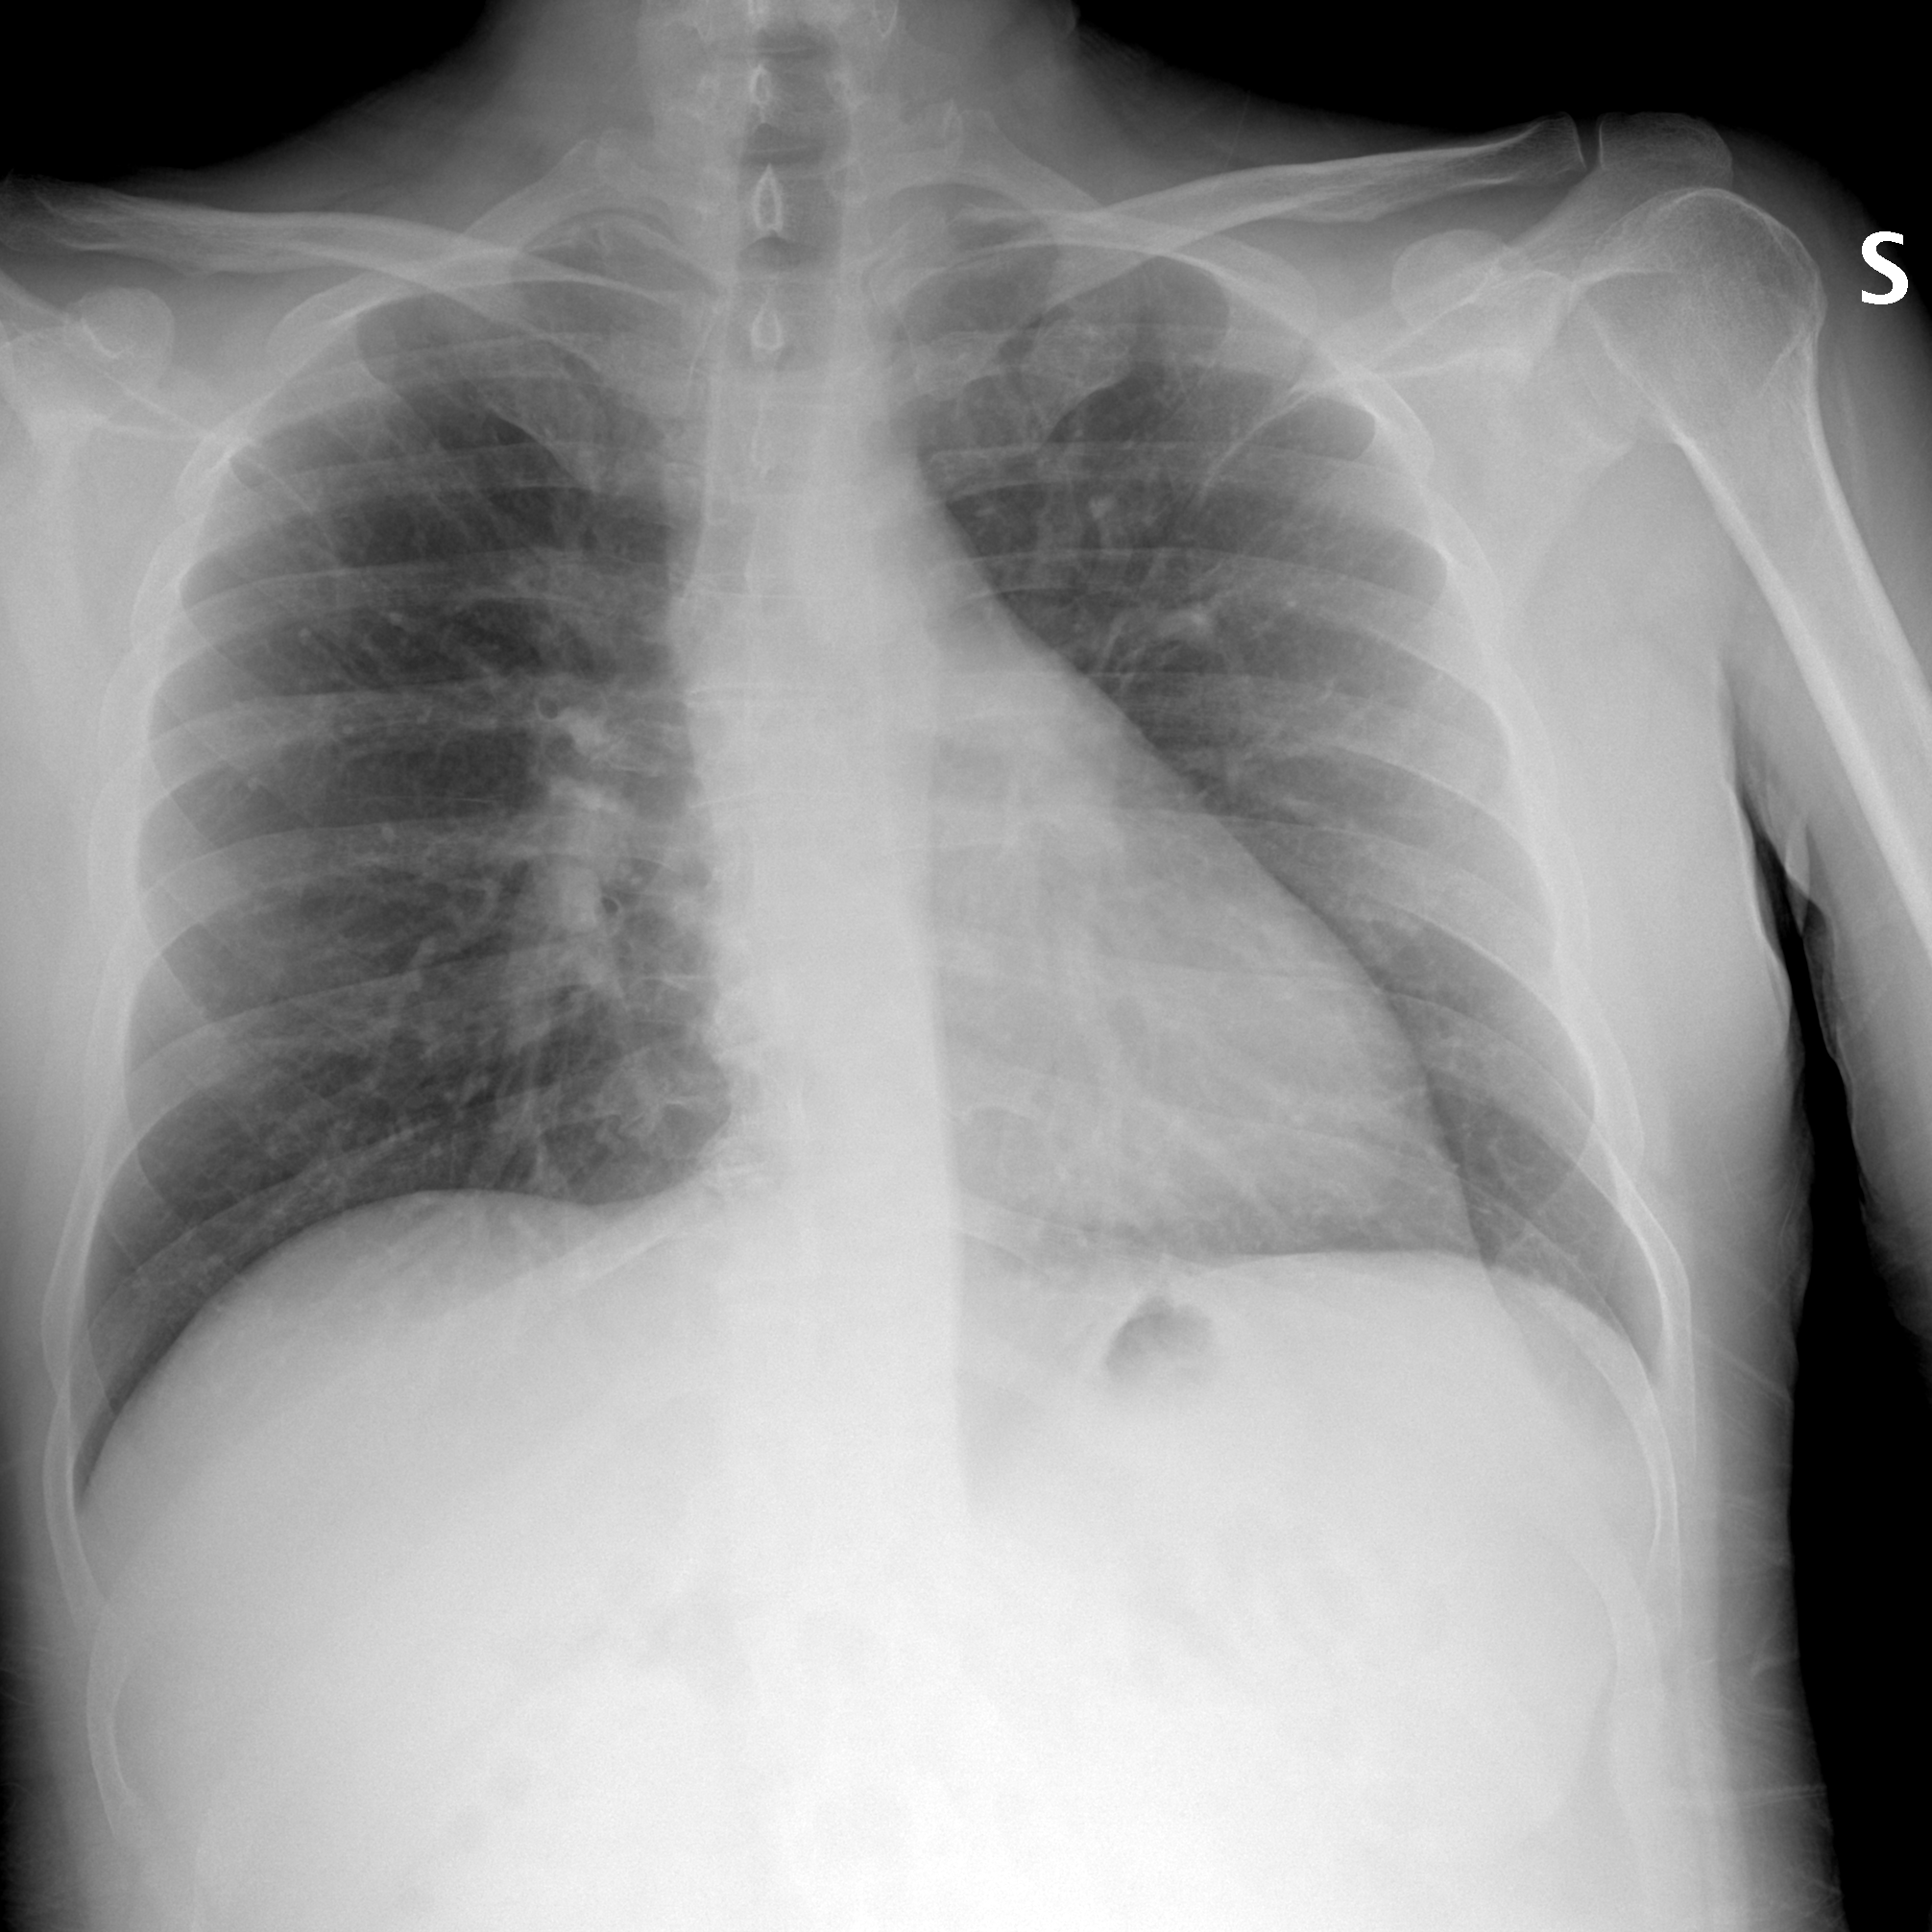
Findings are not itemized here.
Chest X-ray (CXR).
LABORATORY (SARS-CoV-2, nasopharyngeal swab):
Positive.